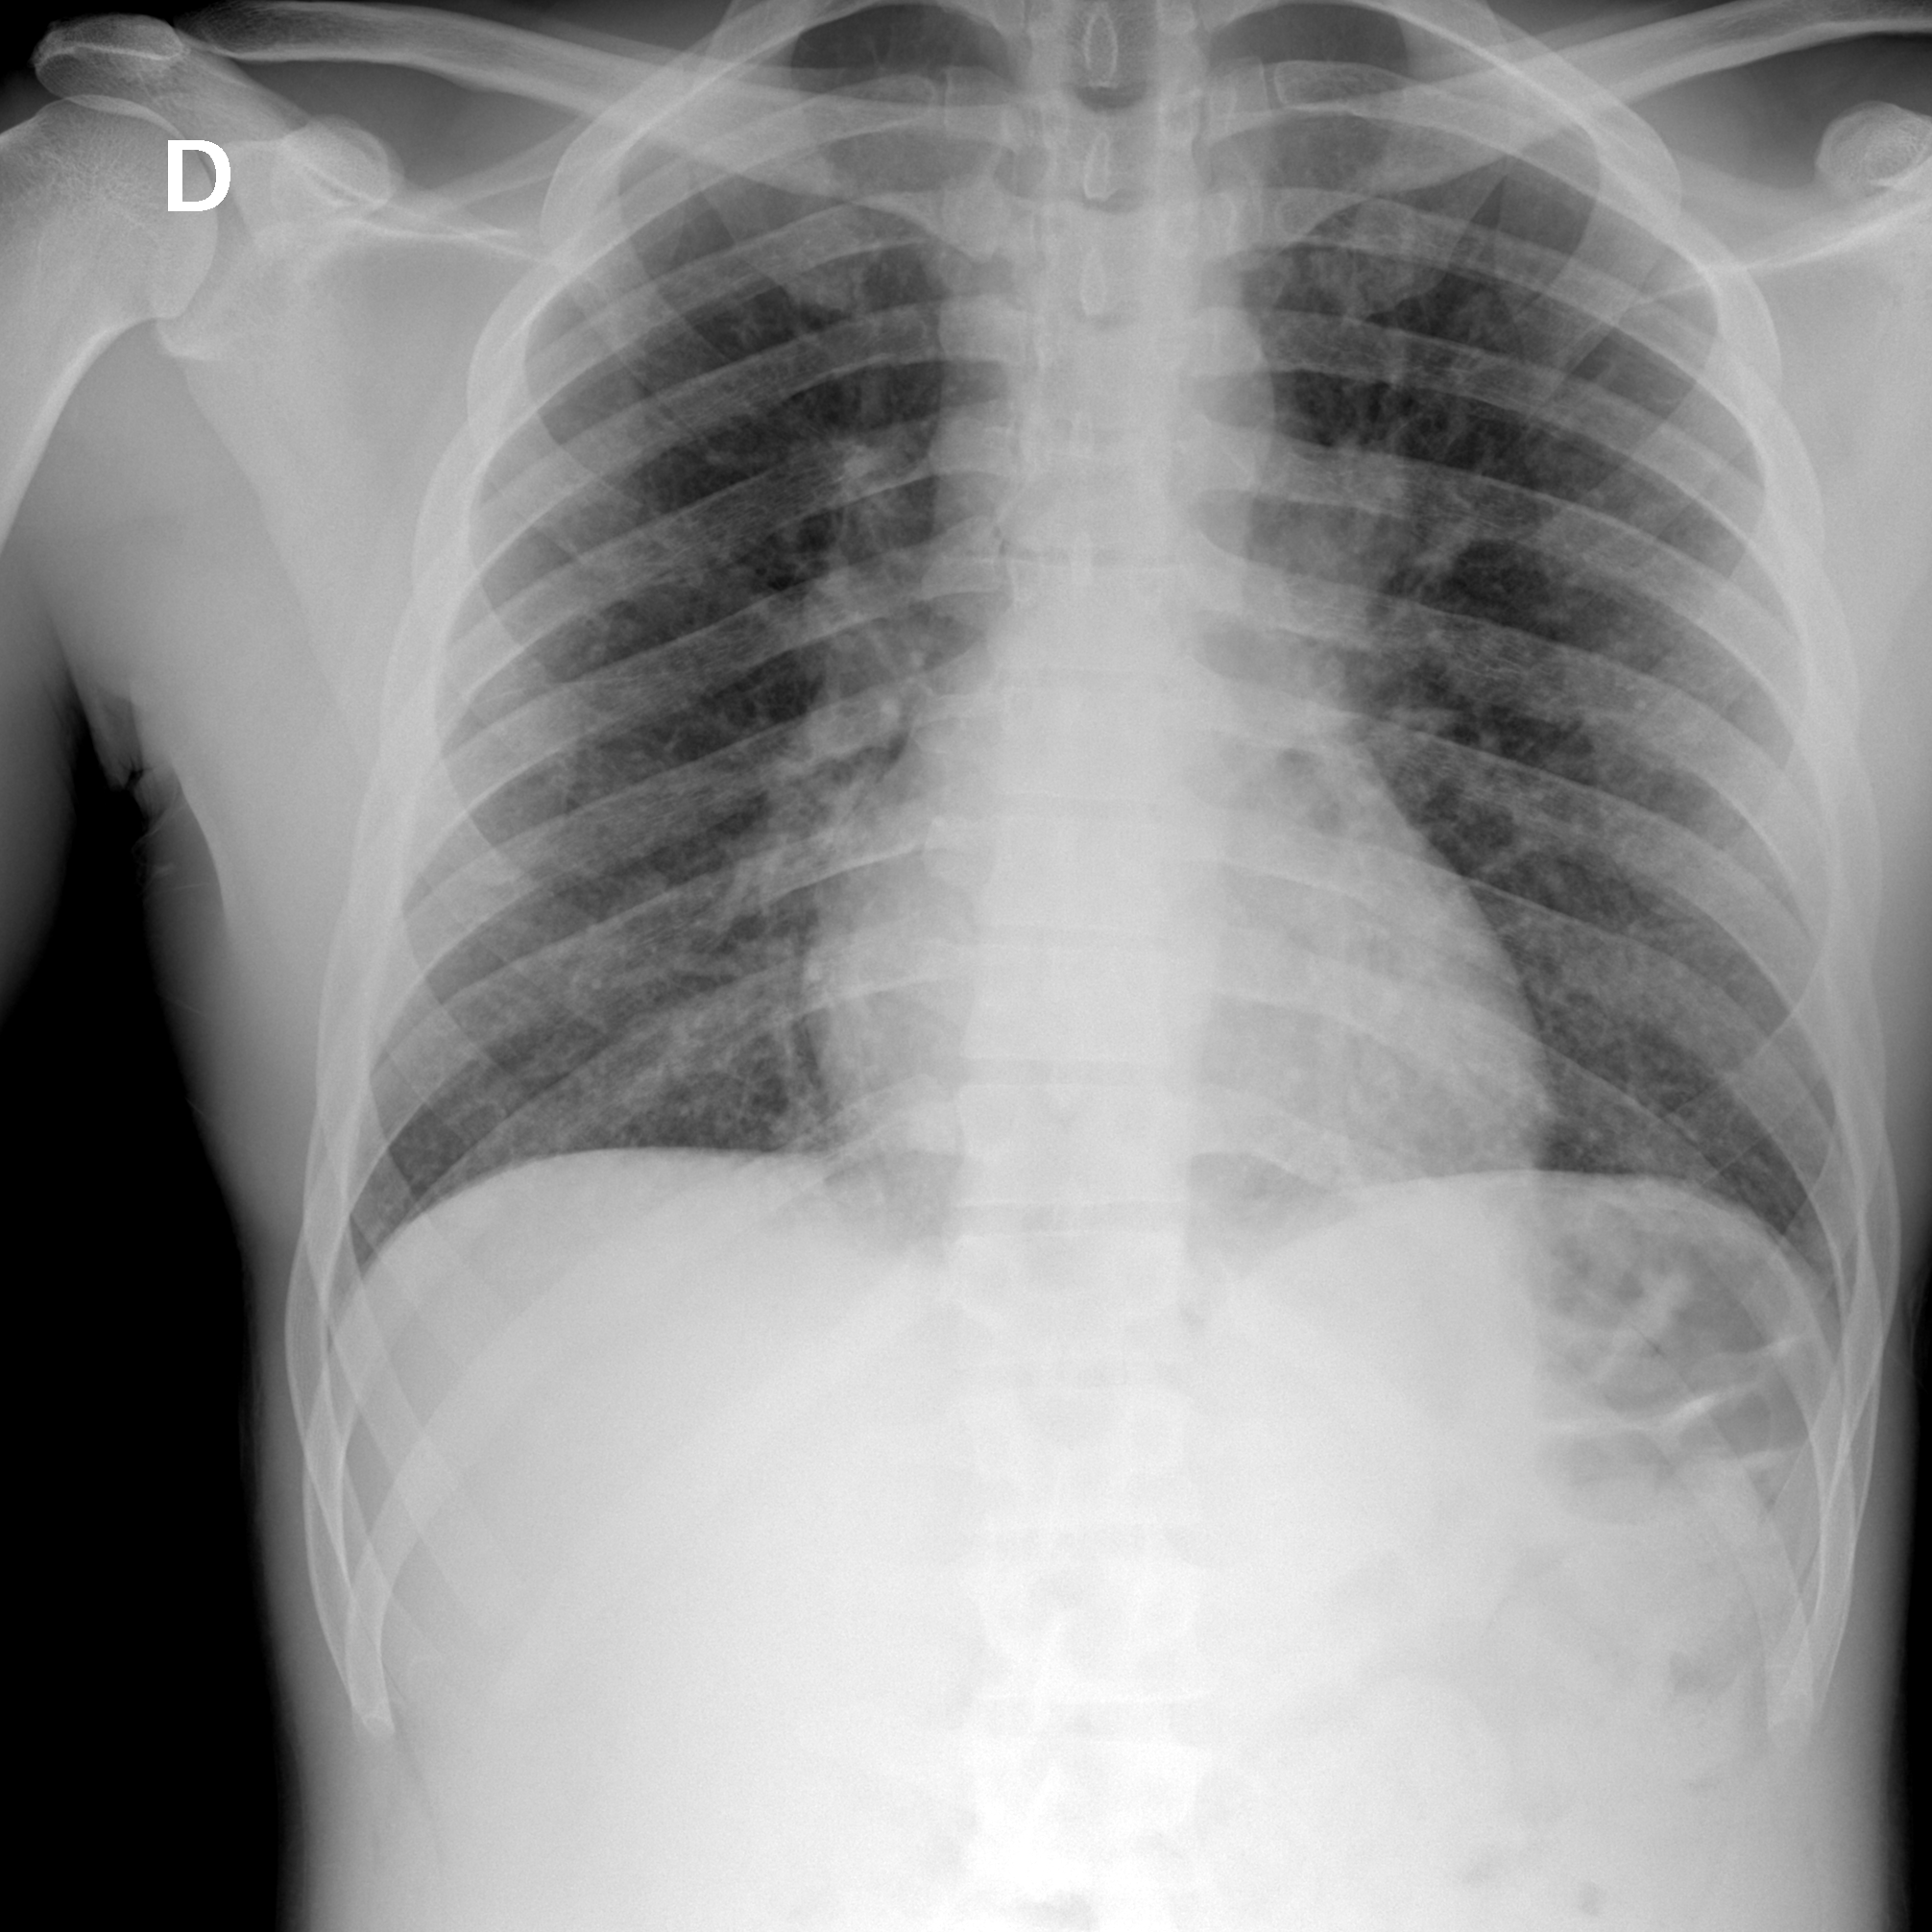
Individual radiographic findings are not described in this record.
{
  "study": "chest radiograph",
  "view": "AP (anteroposterior)",
  "sars_cov_2_swab": "positive"
}